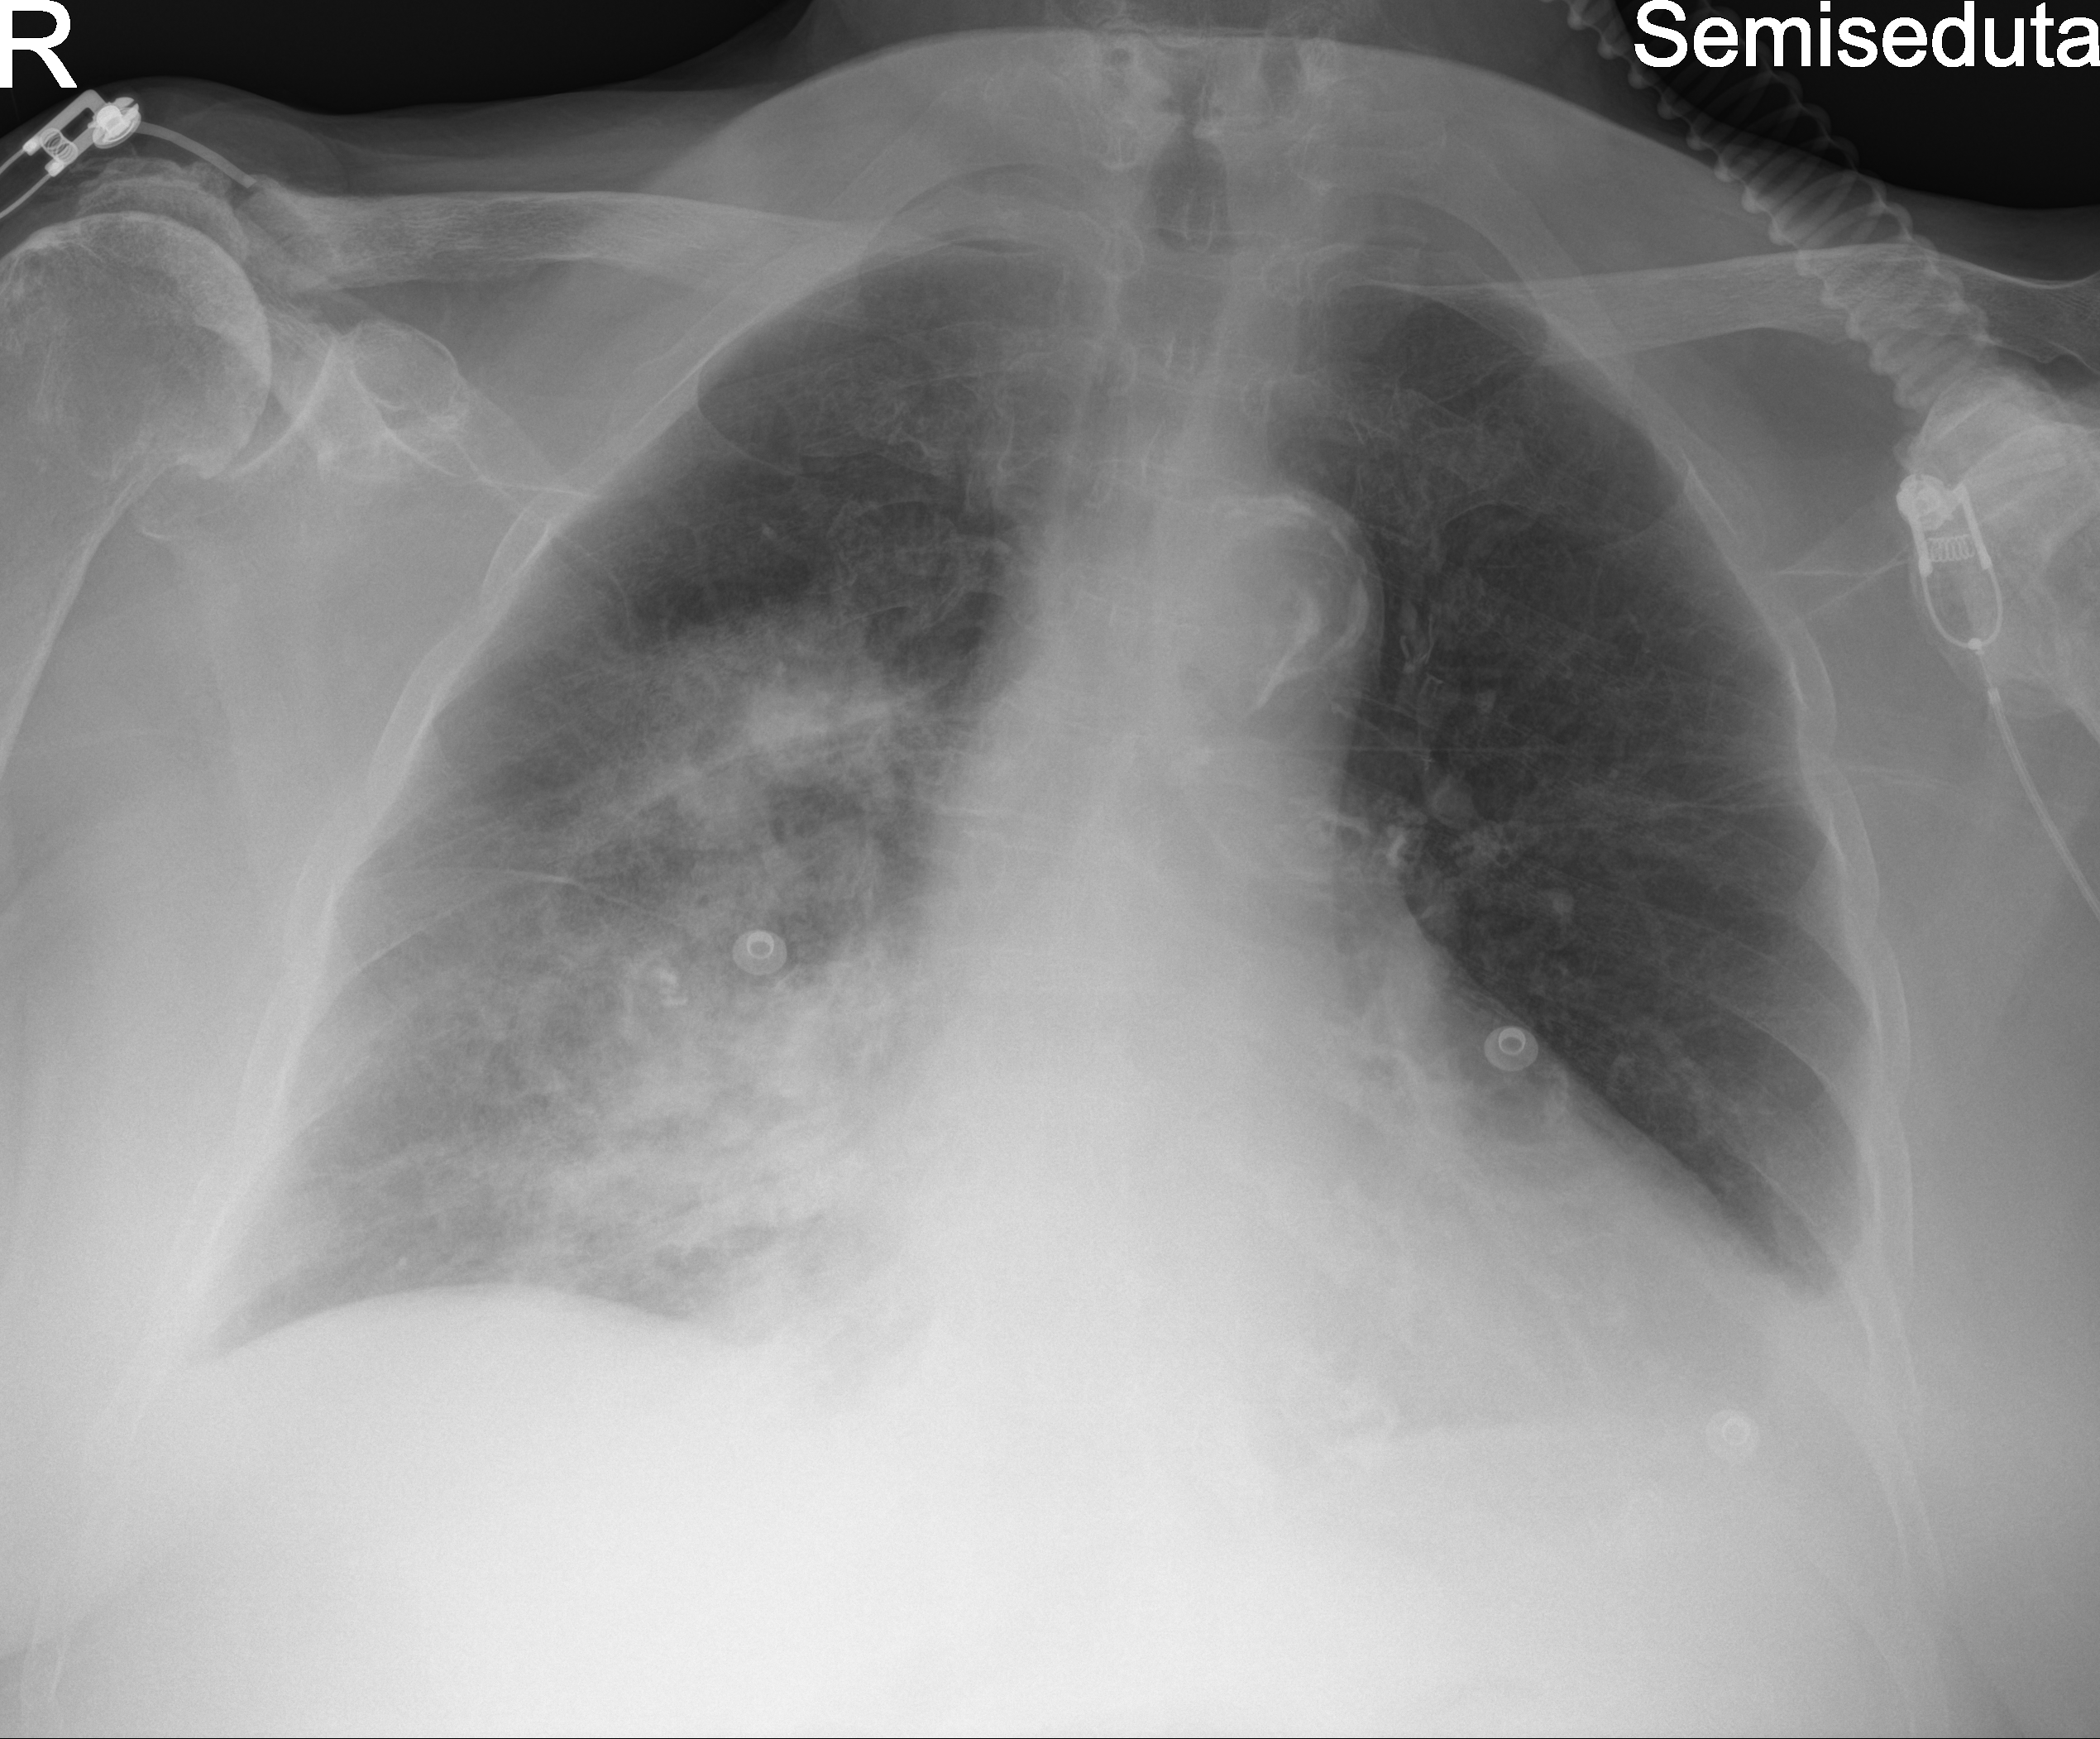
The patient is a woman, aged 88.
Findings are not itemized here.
Examination: chest radiograph, single AP view.
The patient's COVID-19 swab test came back positive.